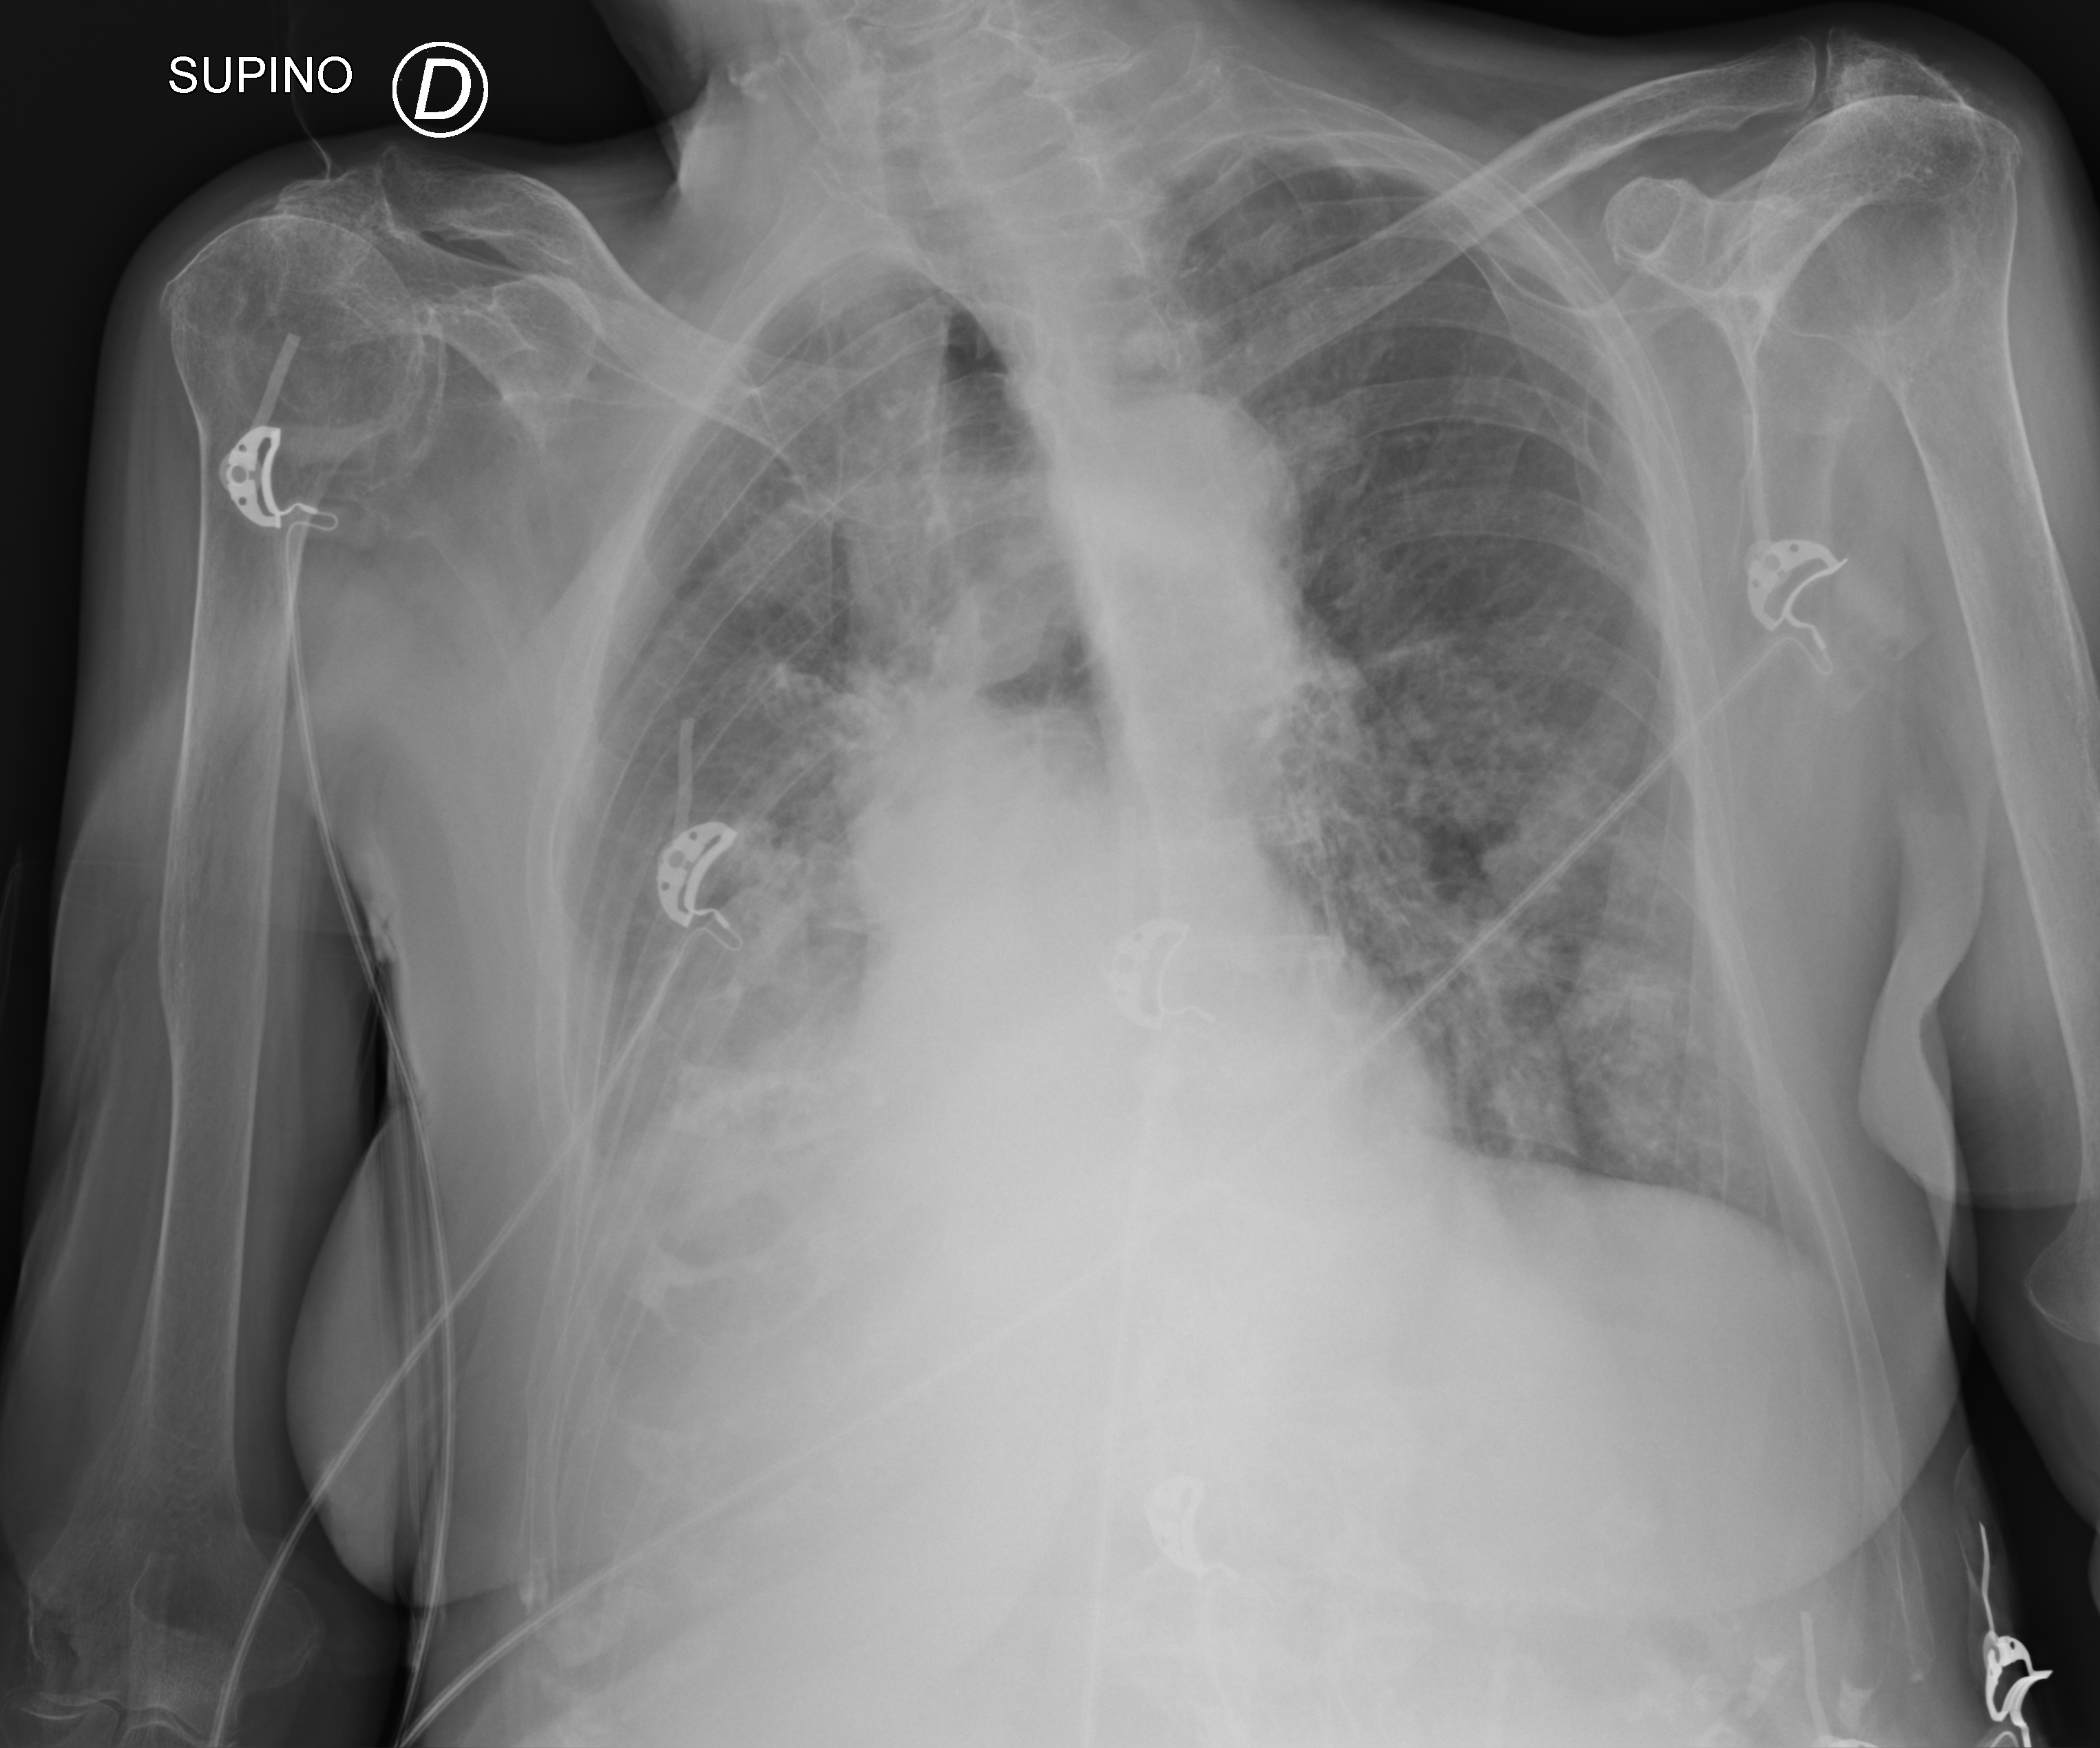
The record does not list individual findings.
Plain film of the chest, AP view.
LABORATORY (SARS-CoV-2, nasopharyngeal swab):
Negative (virus not detected).
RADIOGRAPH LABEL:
Abnormal finding present.